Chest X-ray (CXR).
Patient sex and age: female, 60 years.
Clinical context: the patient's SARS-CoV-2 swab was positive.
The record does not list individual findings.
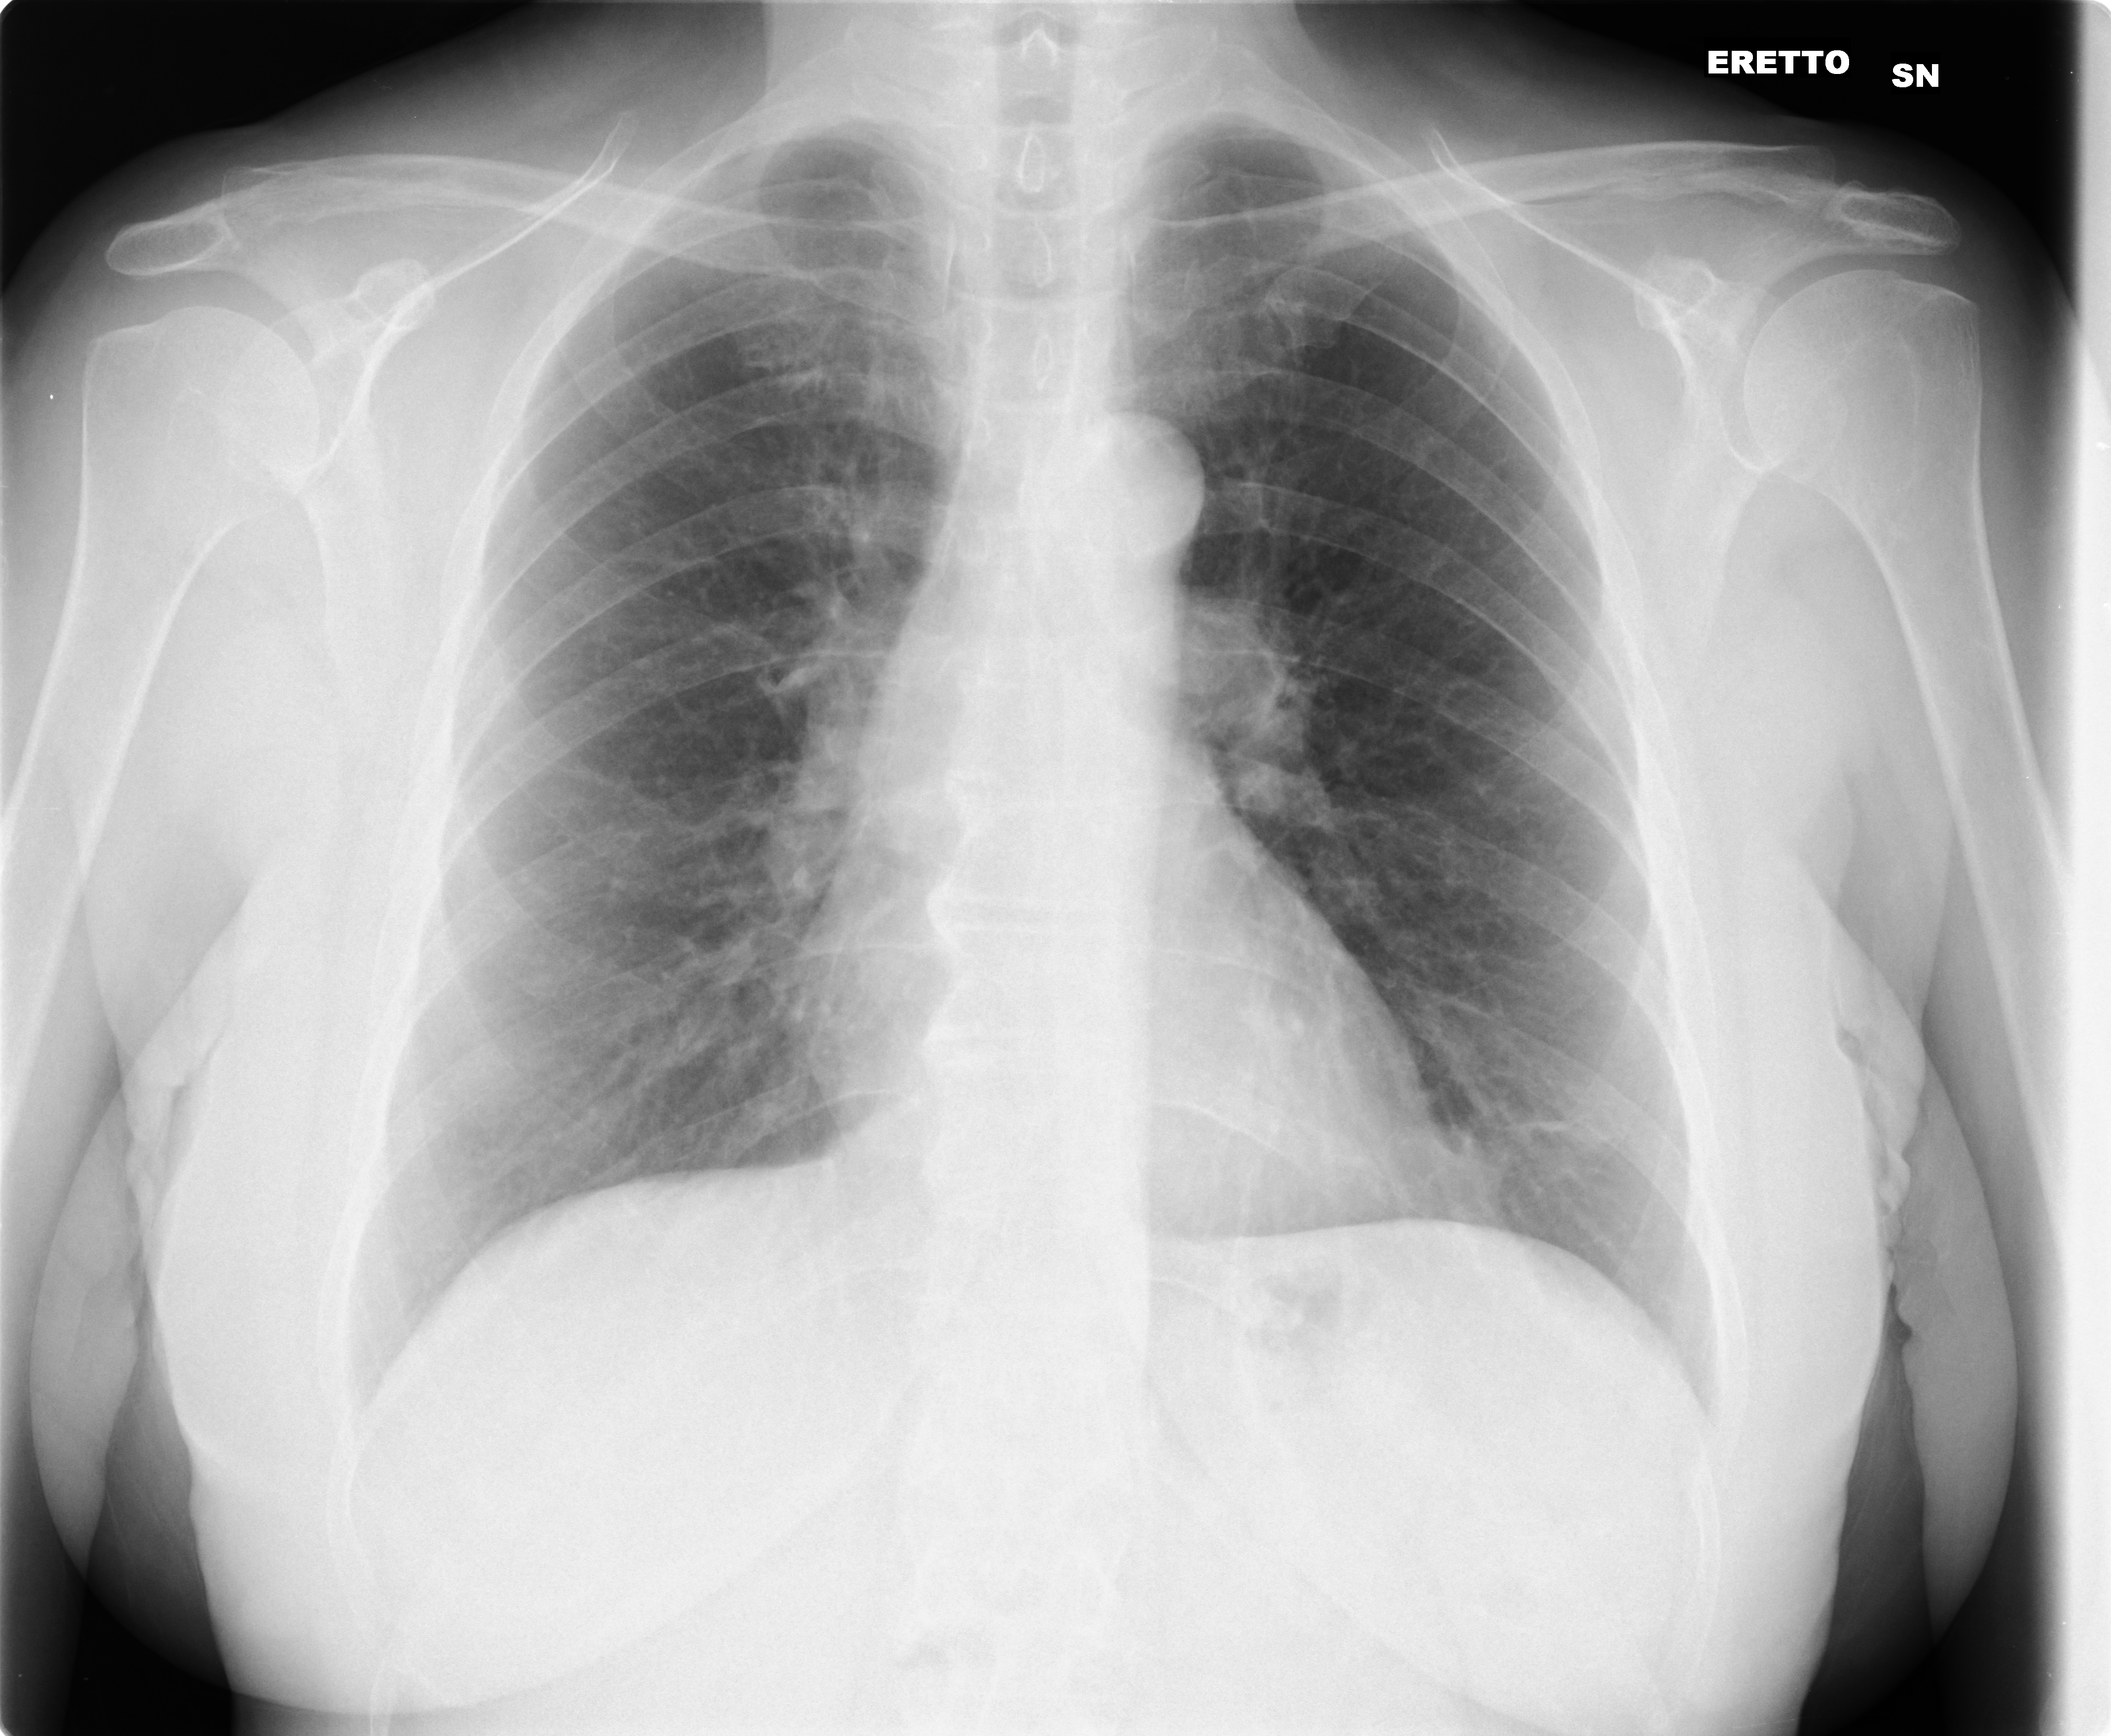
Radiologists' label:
No apparent lung abnormality.